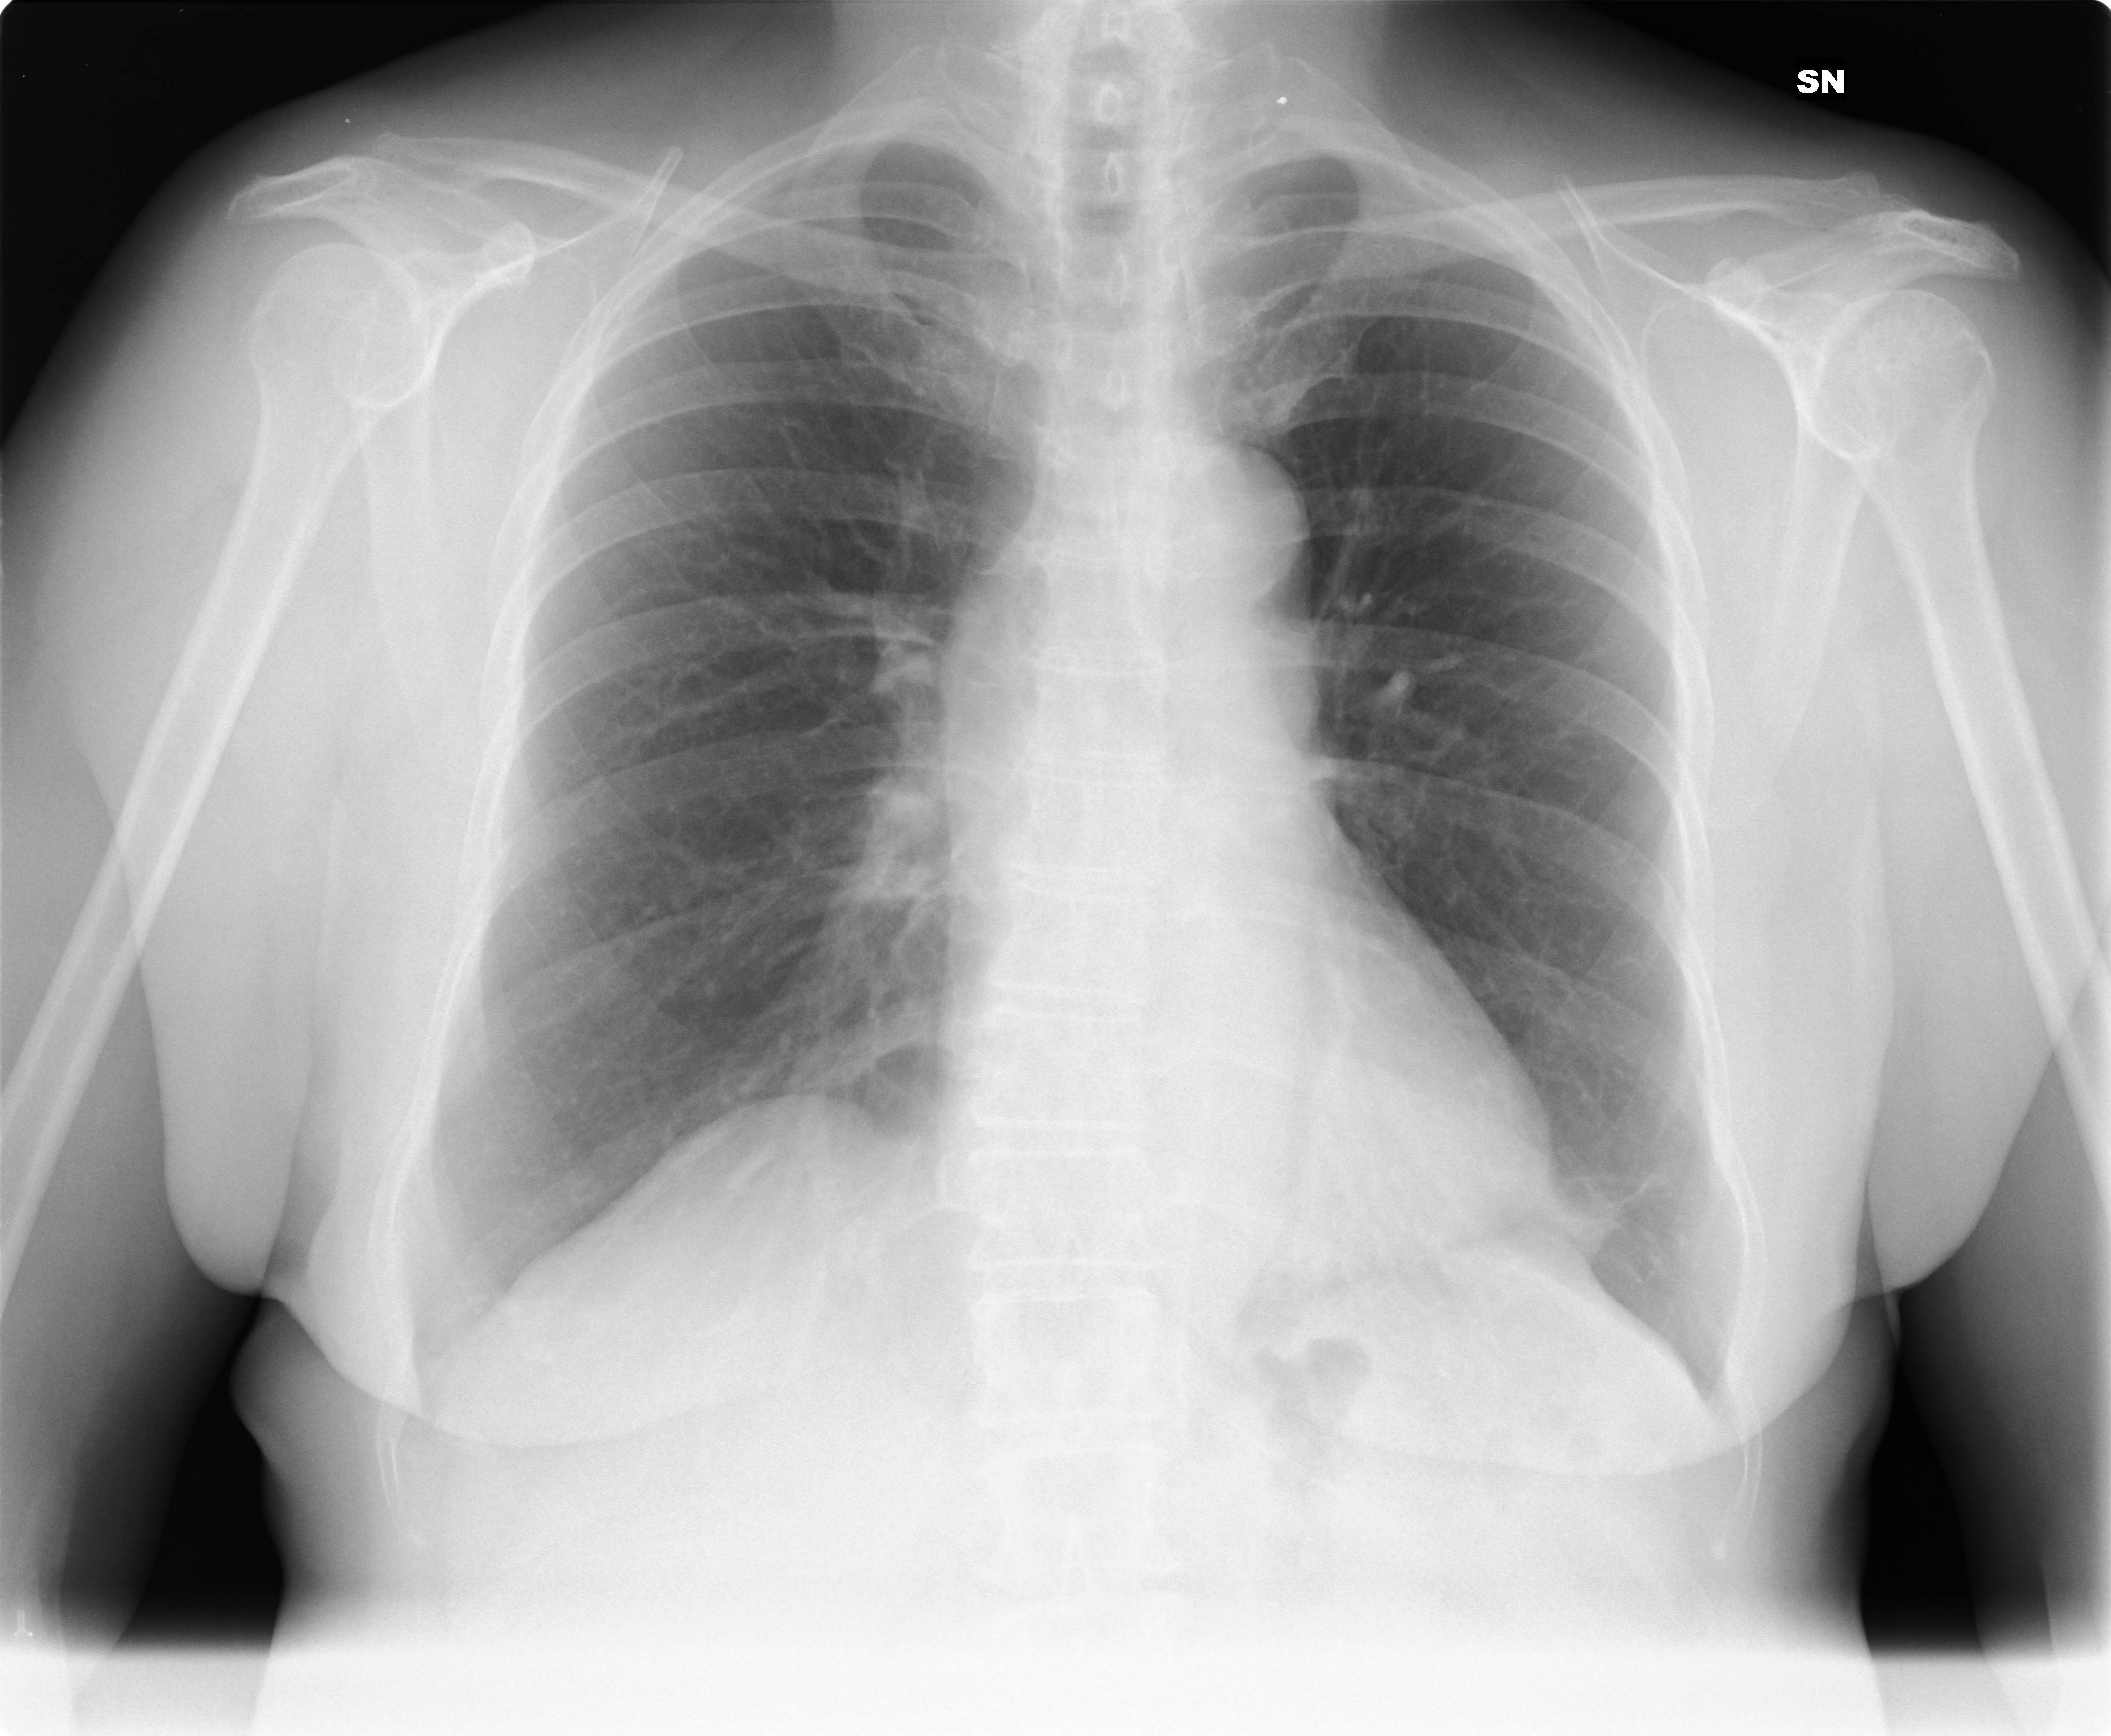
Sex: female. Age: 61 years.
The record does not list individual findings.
Radiograph of the thorax.
SARS-CoV-2 swab:
Negative (virus not detected).
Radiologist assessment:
No apparent lung abnormality.